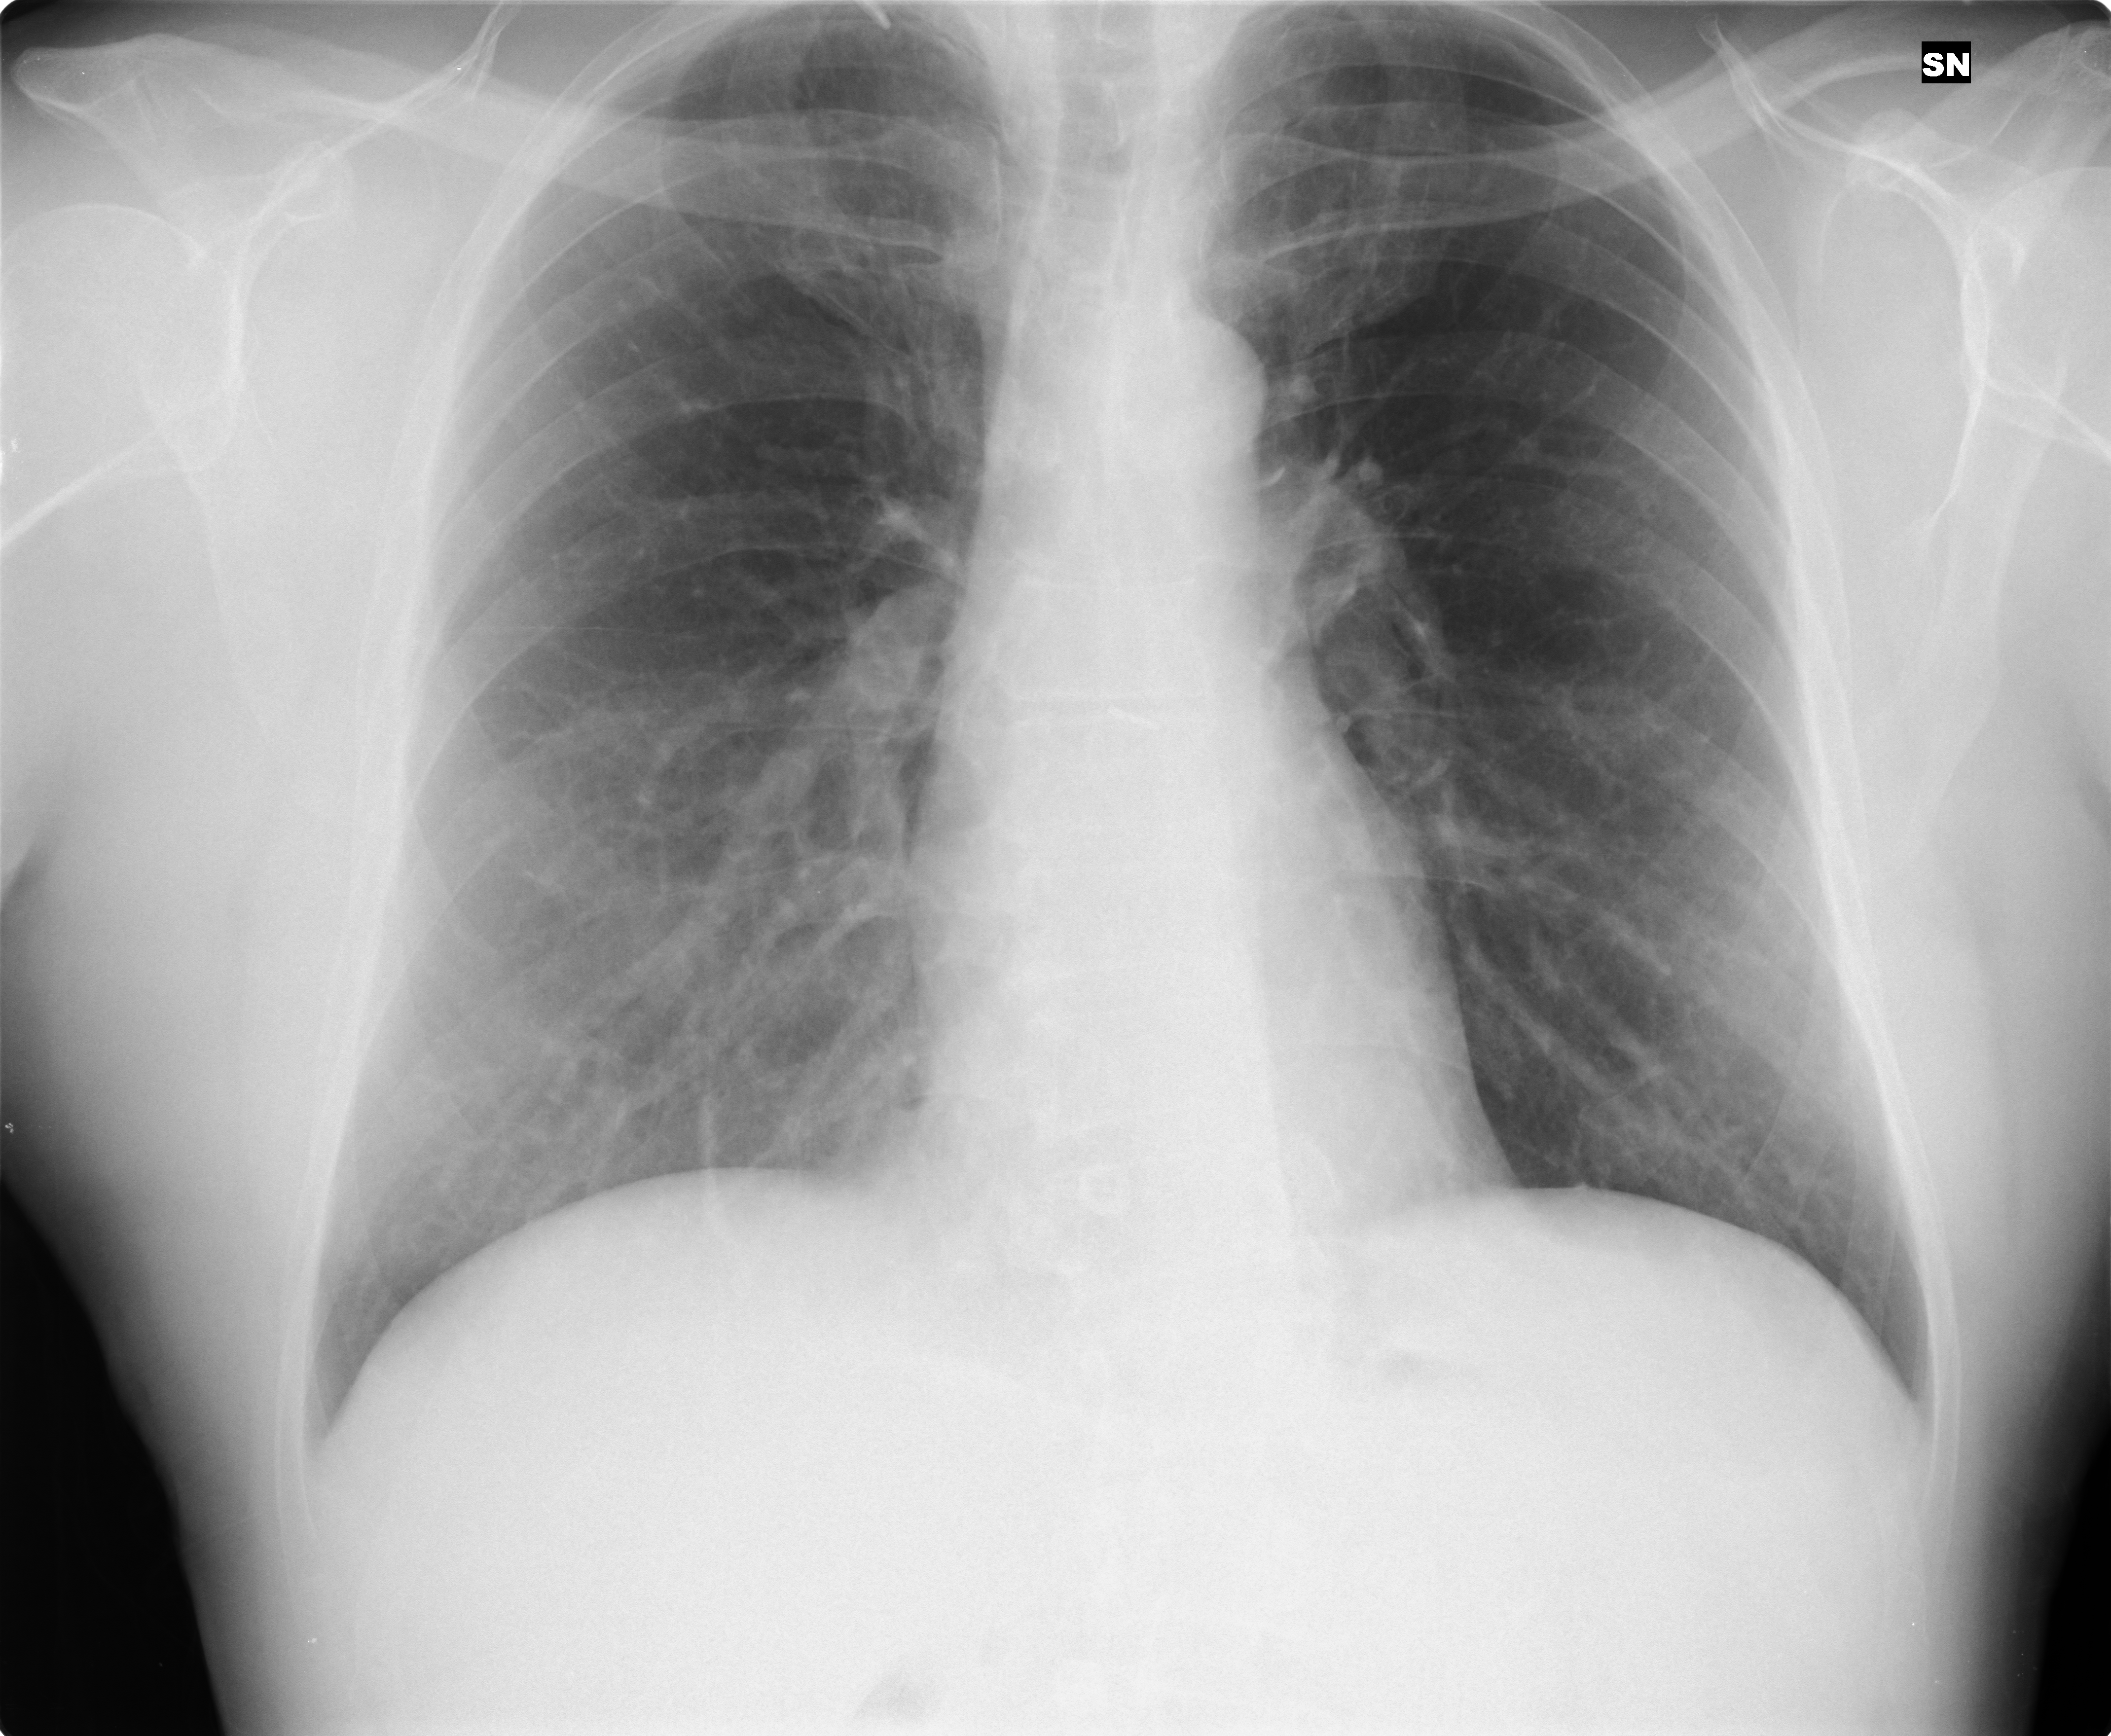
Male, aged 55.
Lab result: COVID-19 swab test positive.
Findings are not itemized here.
Chest X-ray (CXR).
On radiologist review, no apparent lung pathology was seen.